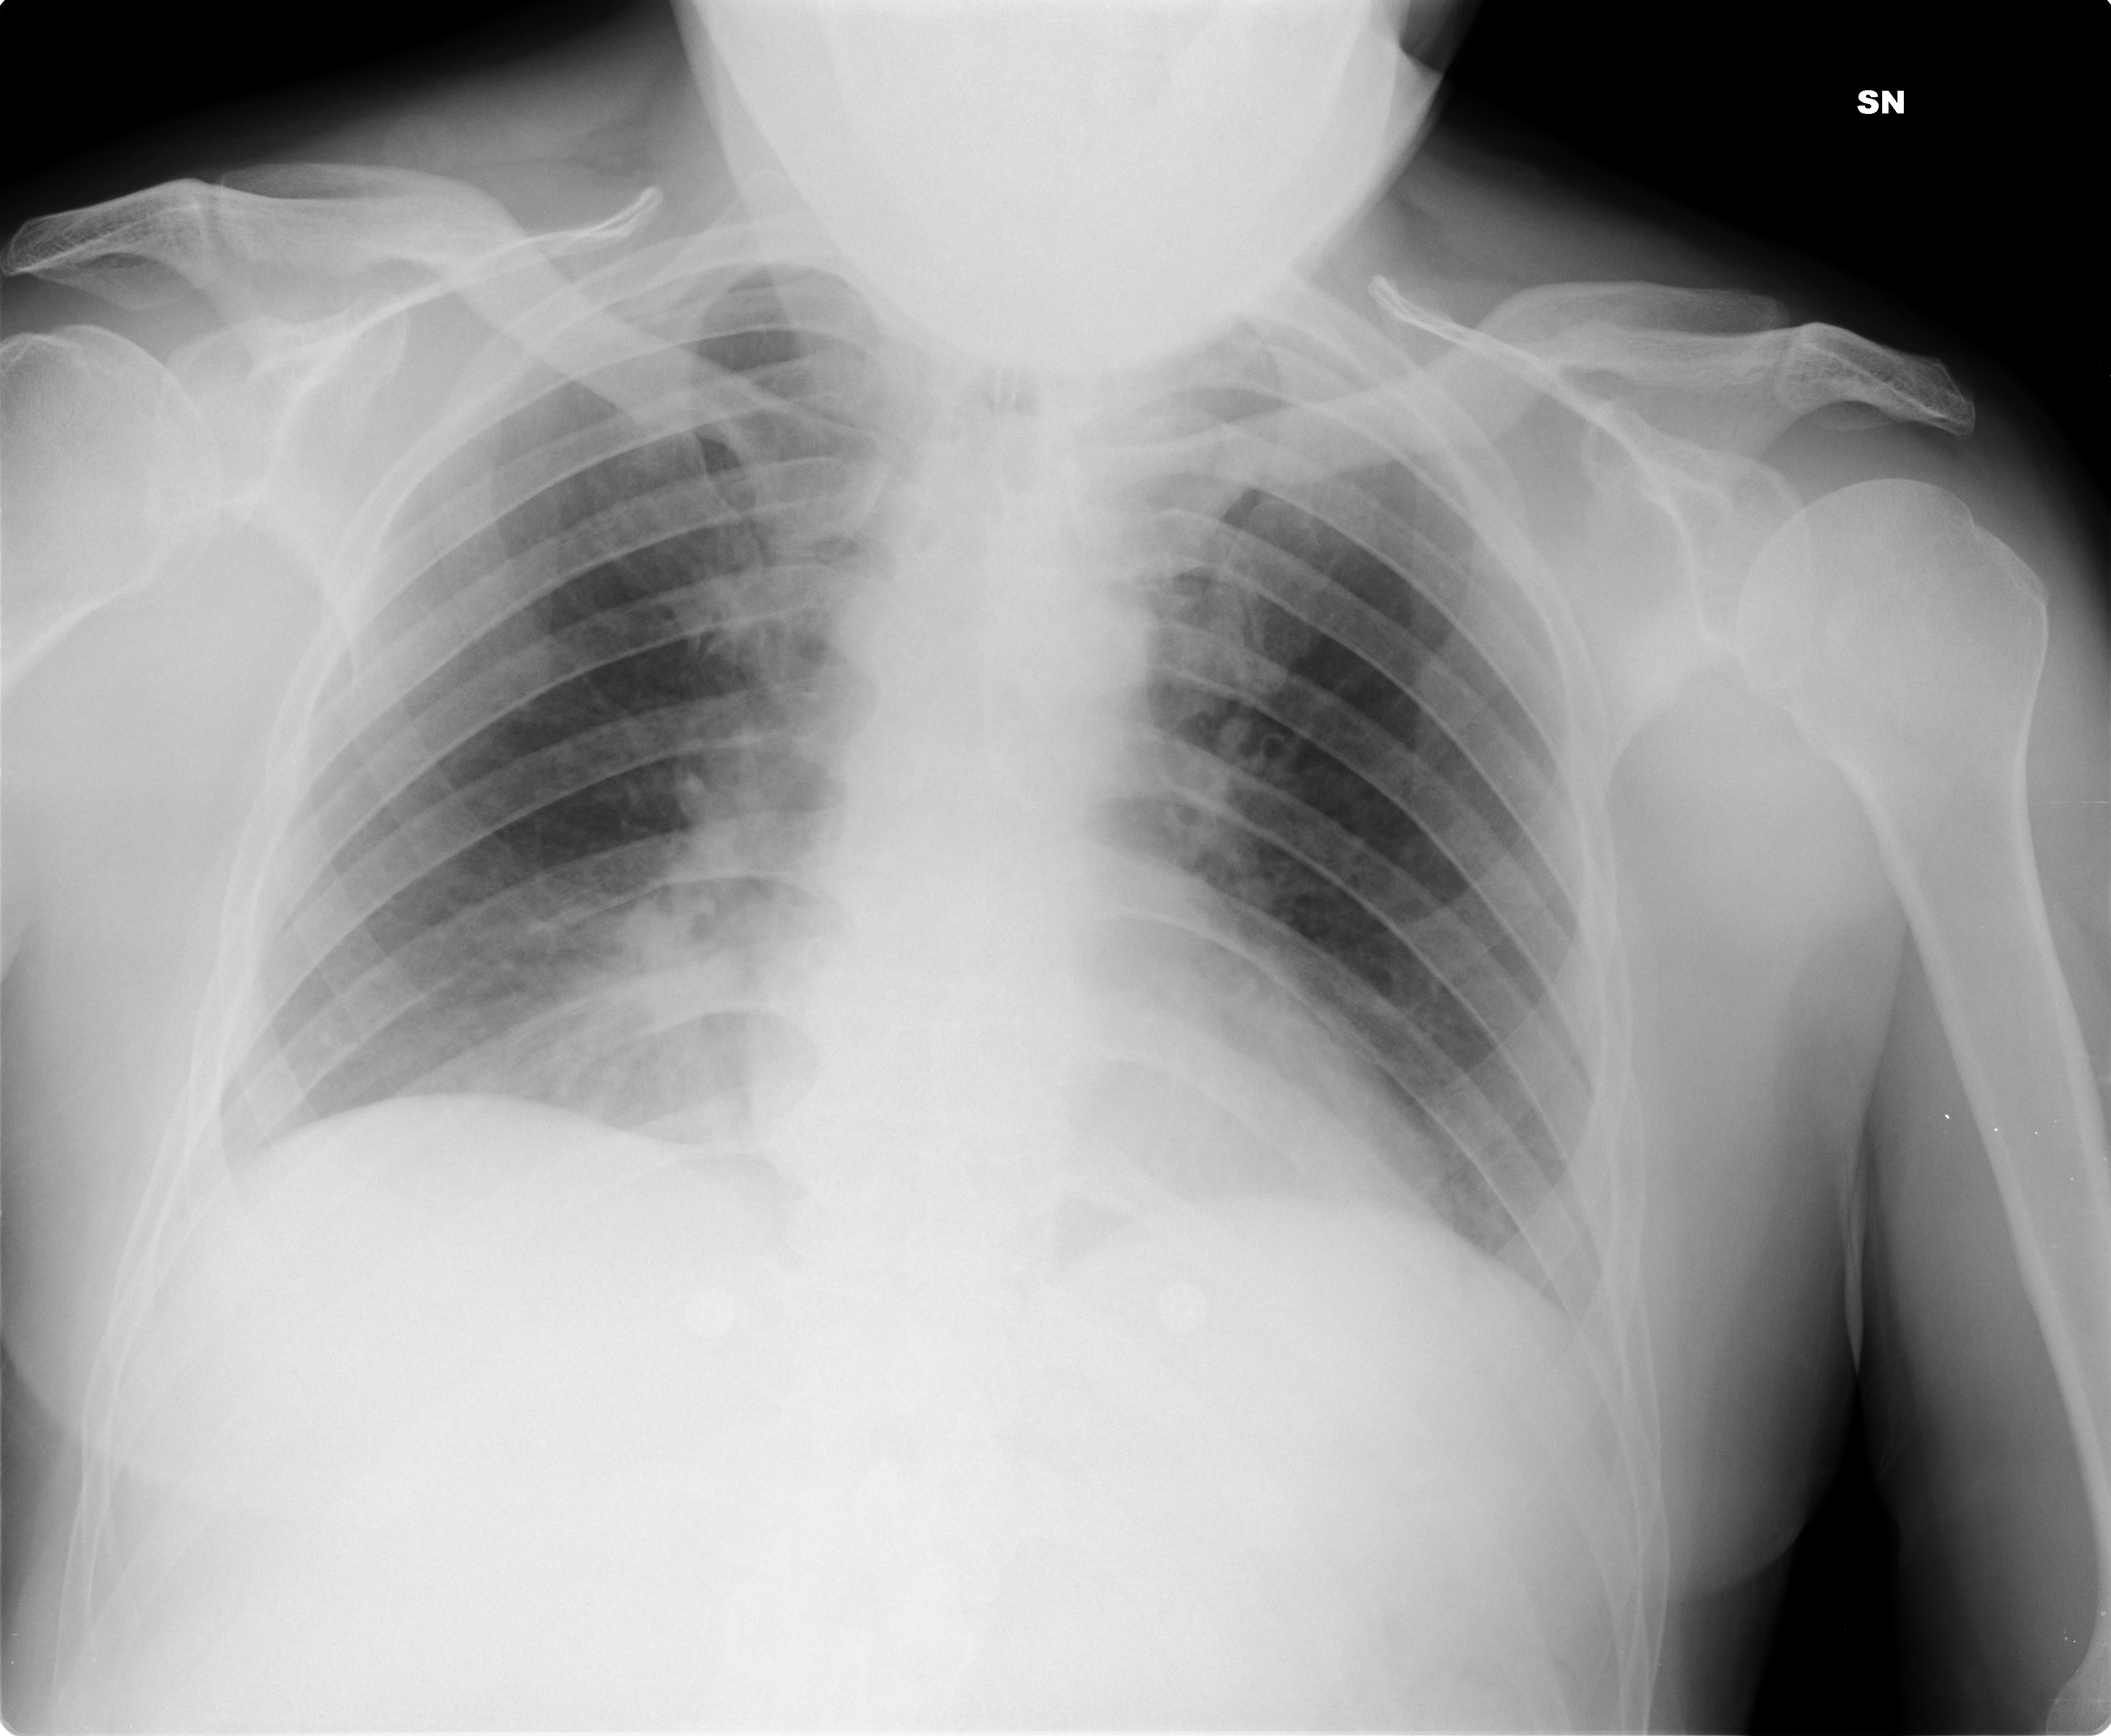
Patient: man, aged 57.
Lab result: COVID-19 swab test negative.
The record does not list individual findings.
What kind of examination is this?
Plain film of the chest.
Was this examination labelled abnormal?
Yes. On radiologist review, at least one radiological finding was present.